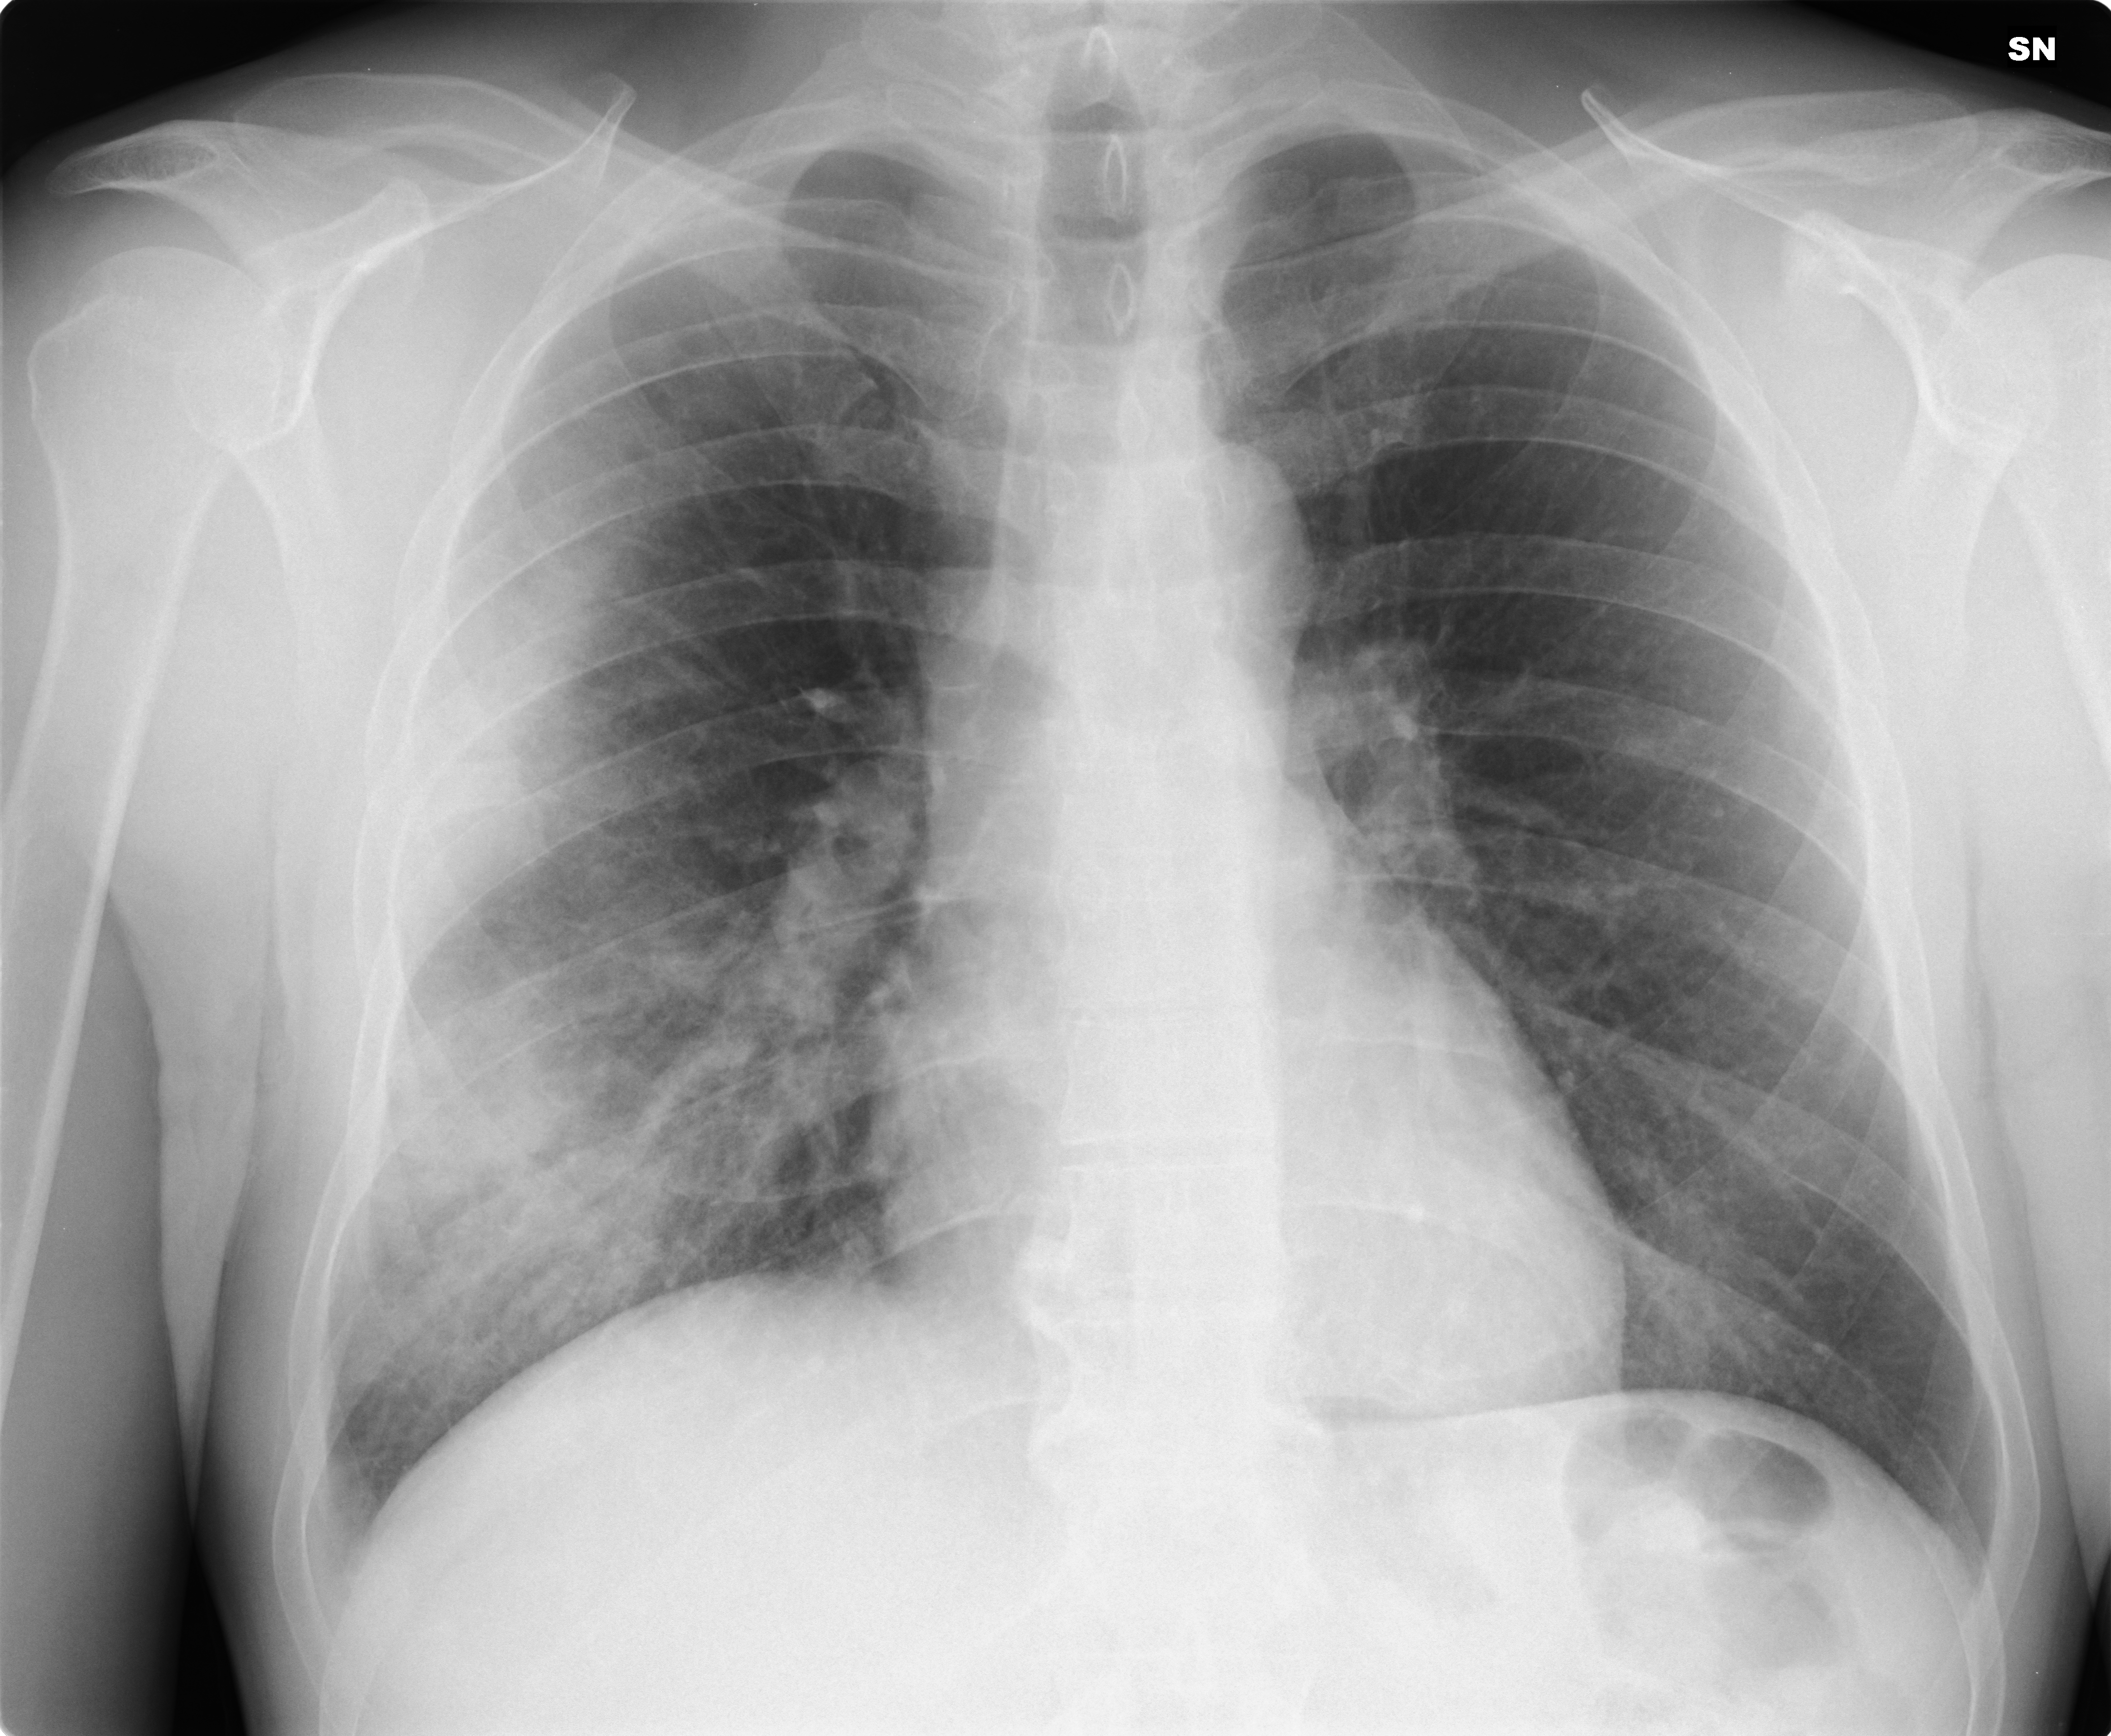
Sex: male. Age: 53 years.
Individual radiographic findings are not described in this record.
Plain film of the chest.
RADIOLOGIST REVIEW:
Radiological finding recorded.
LABORATORY (SARS-CoV-2, nasopharyngeal swab):
Positive.